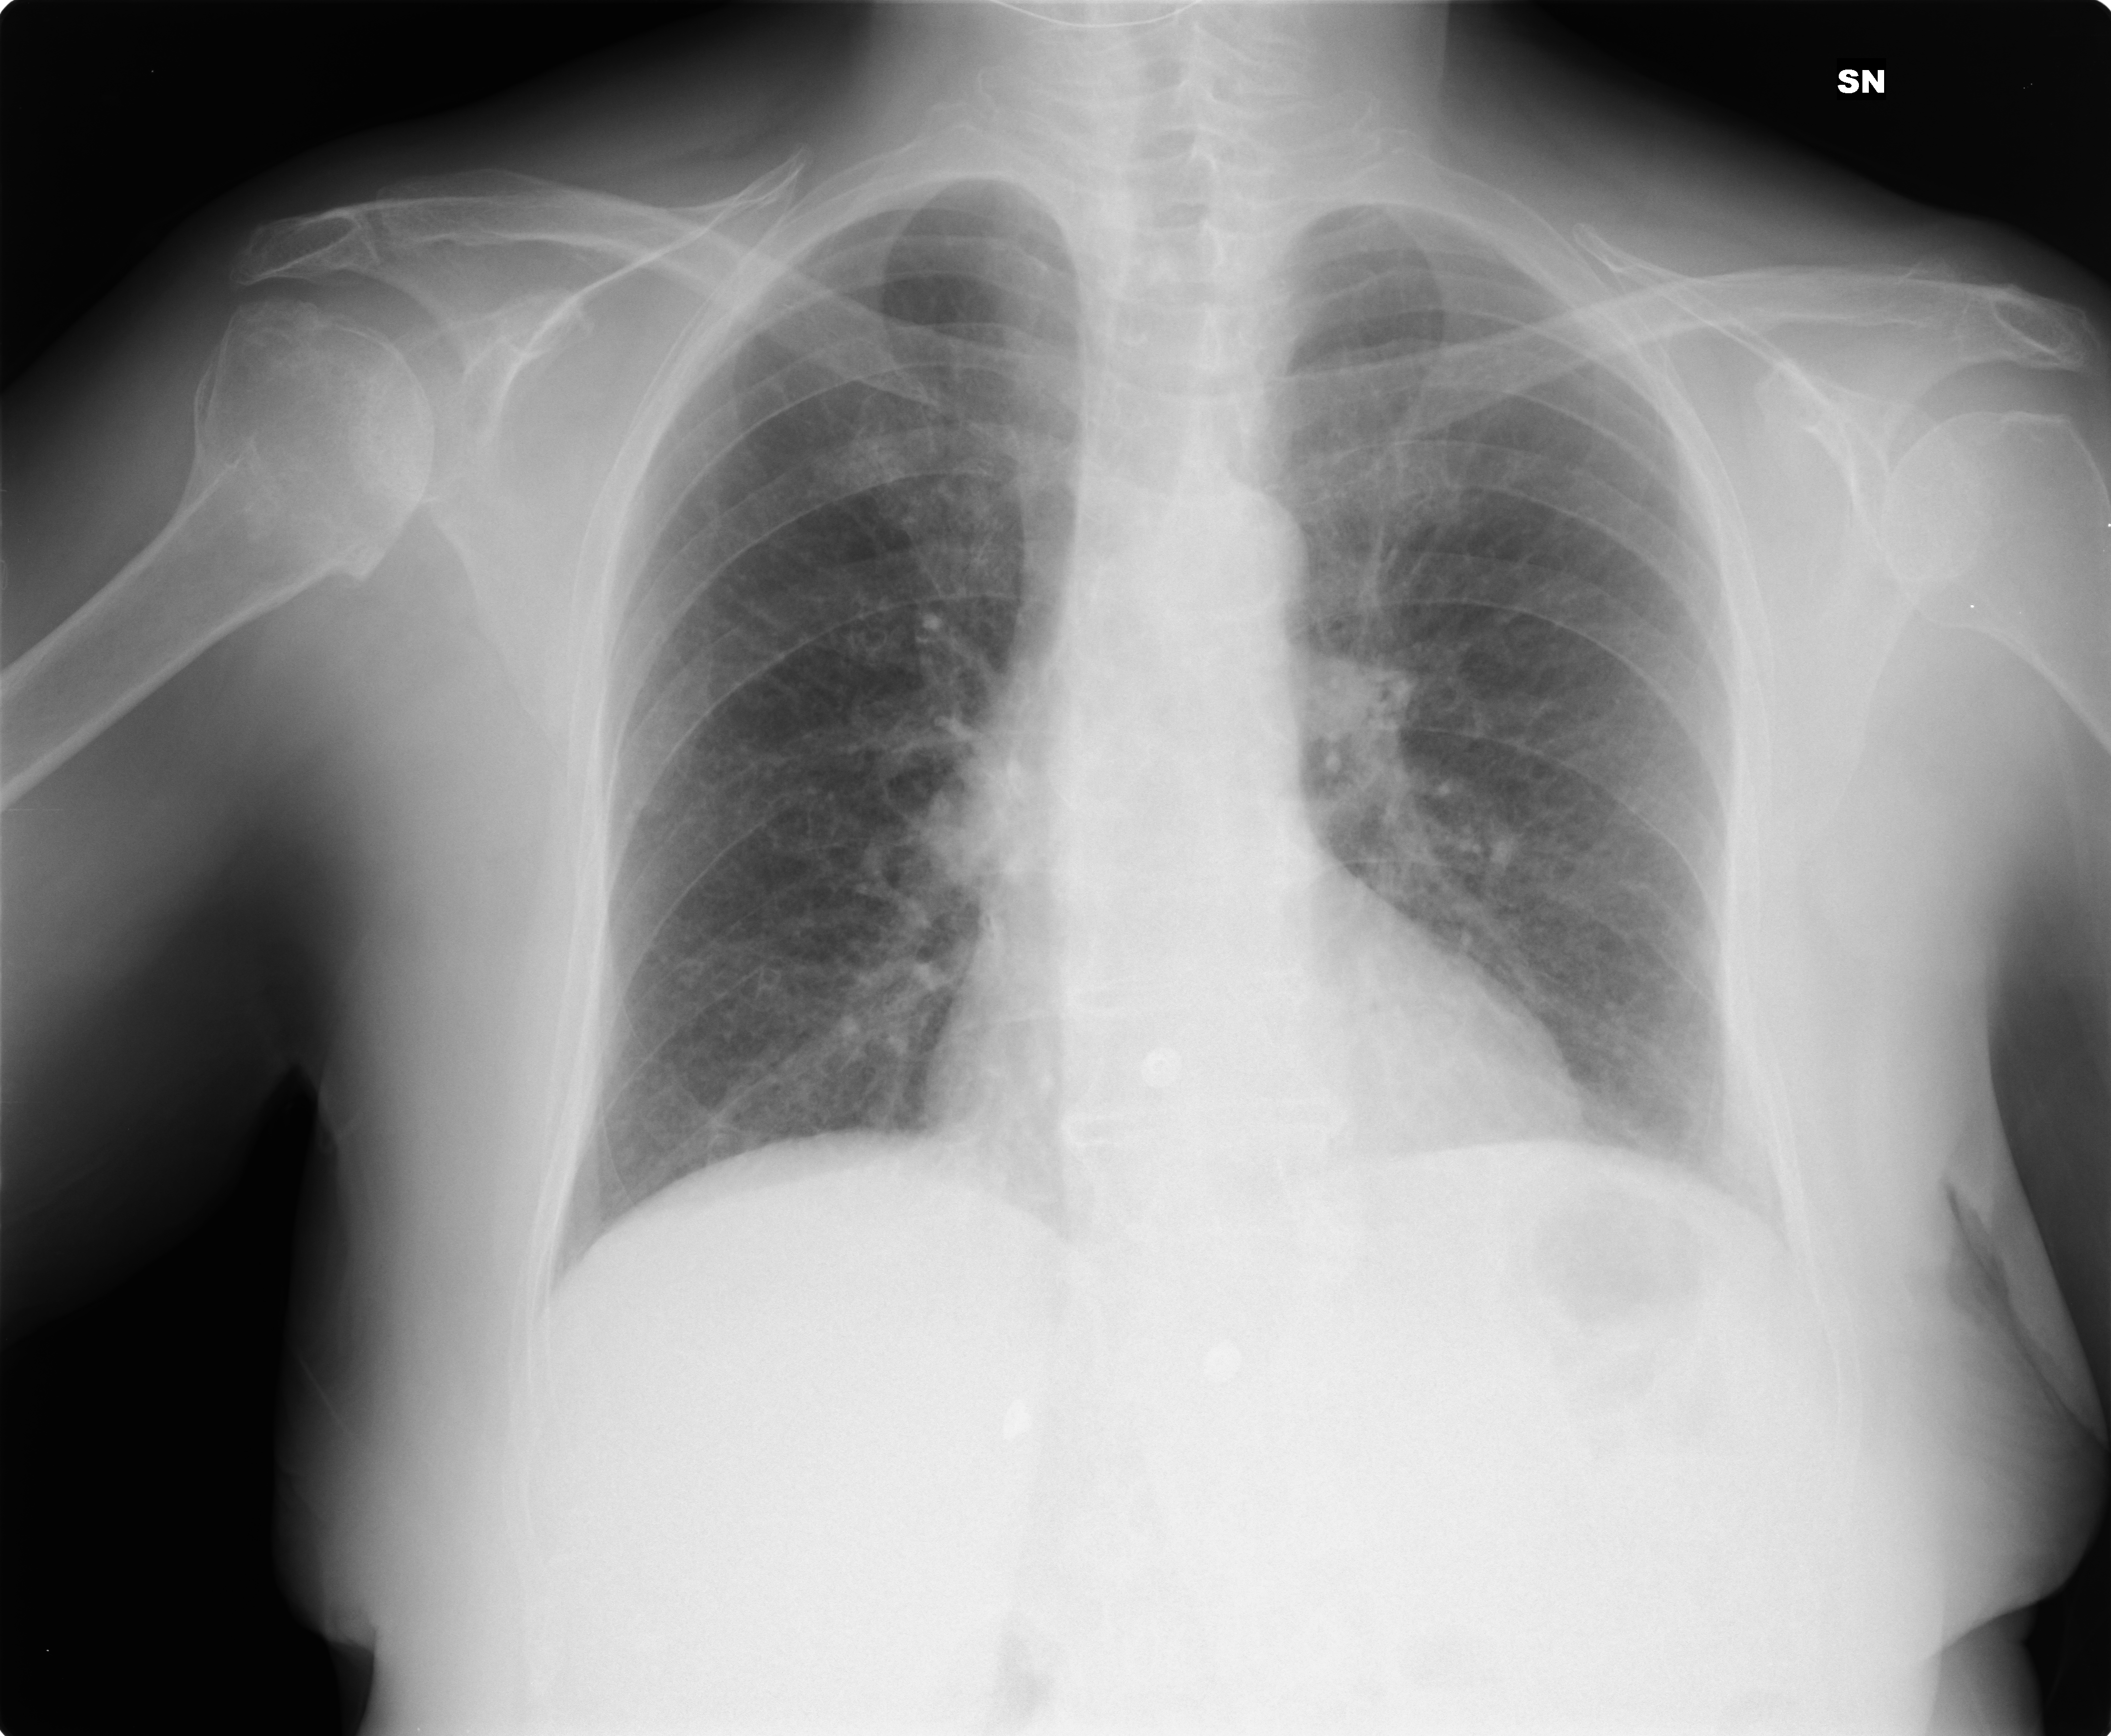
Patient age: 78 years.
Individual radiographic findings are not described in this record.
Examination: chest X-ray
Sex: female
COVID-19 swab: negative
Radiologist review: no apparent lung abnormality